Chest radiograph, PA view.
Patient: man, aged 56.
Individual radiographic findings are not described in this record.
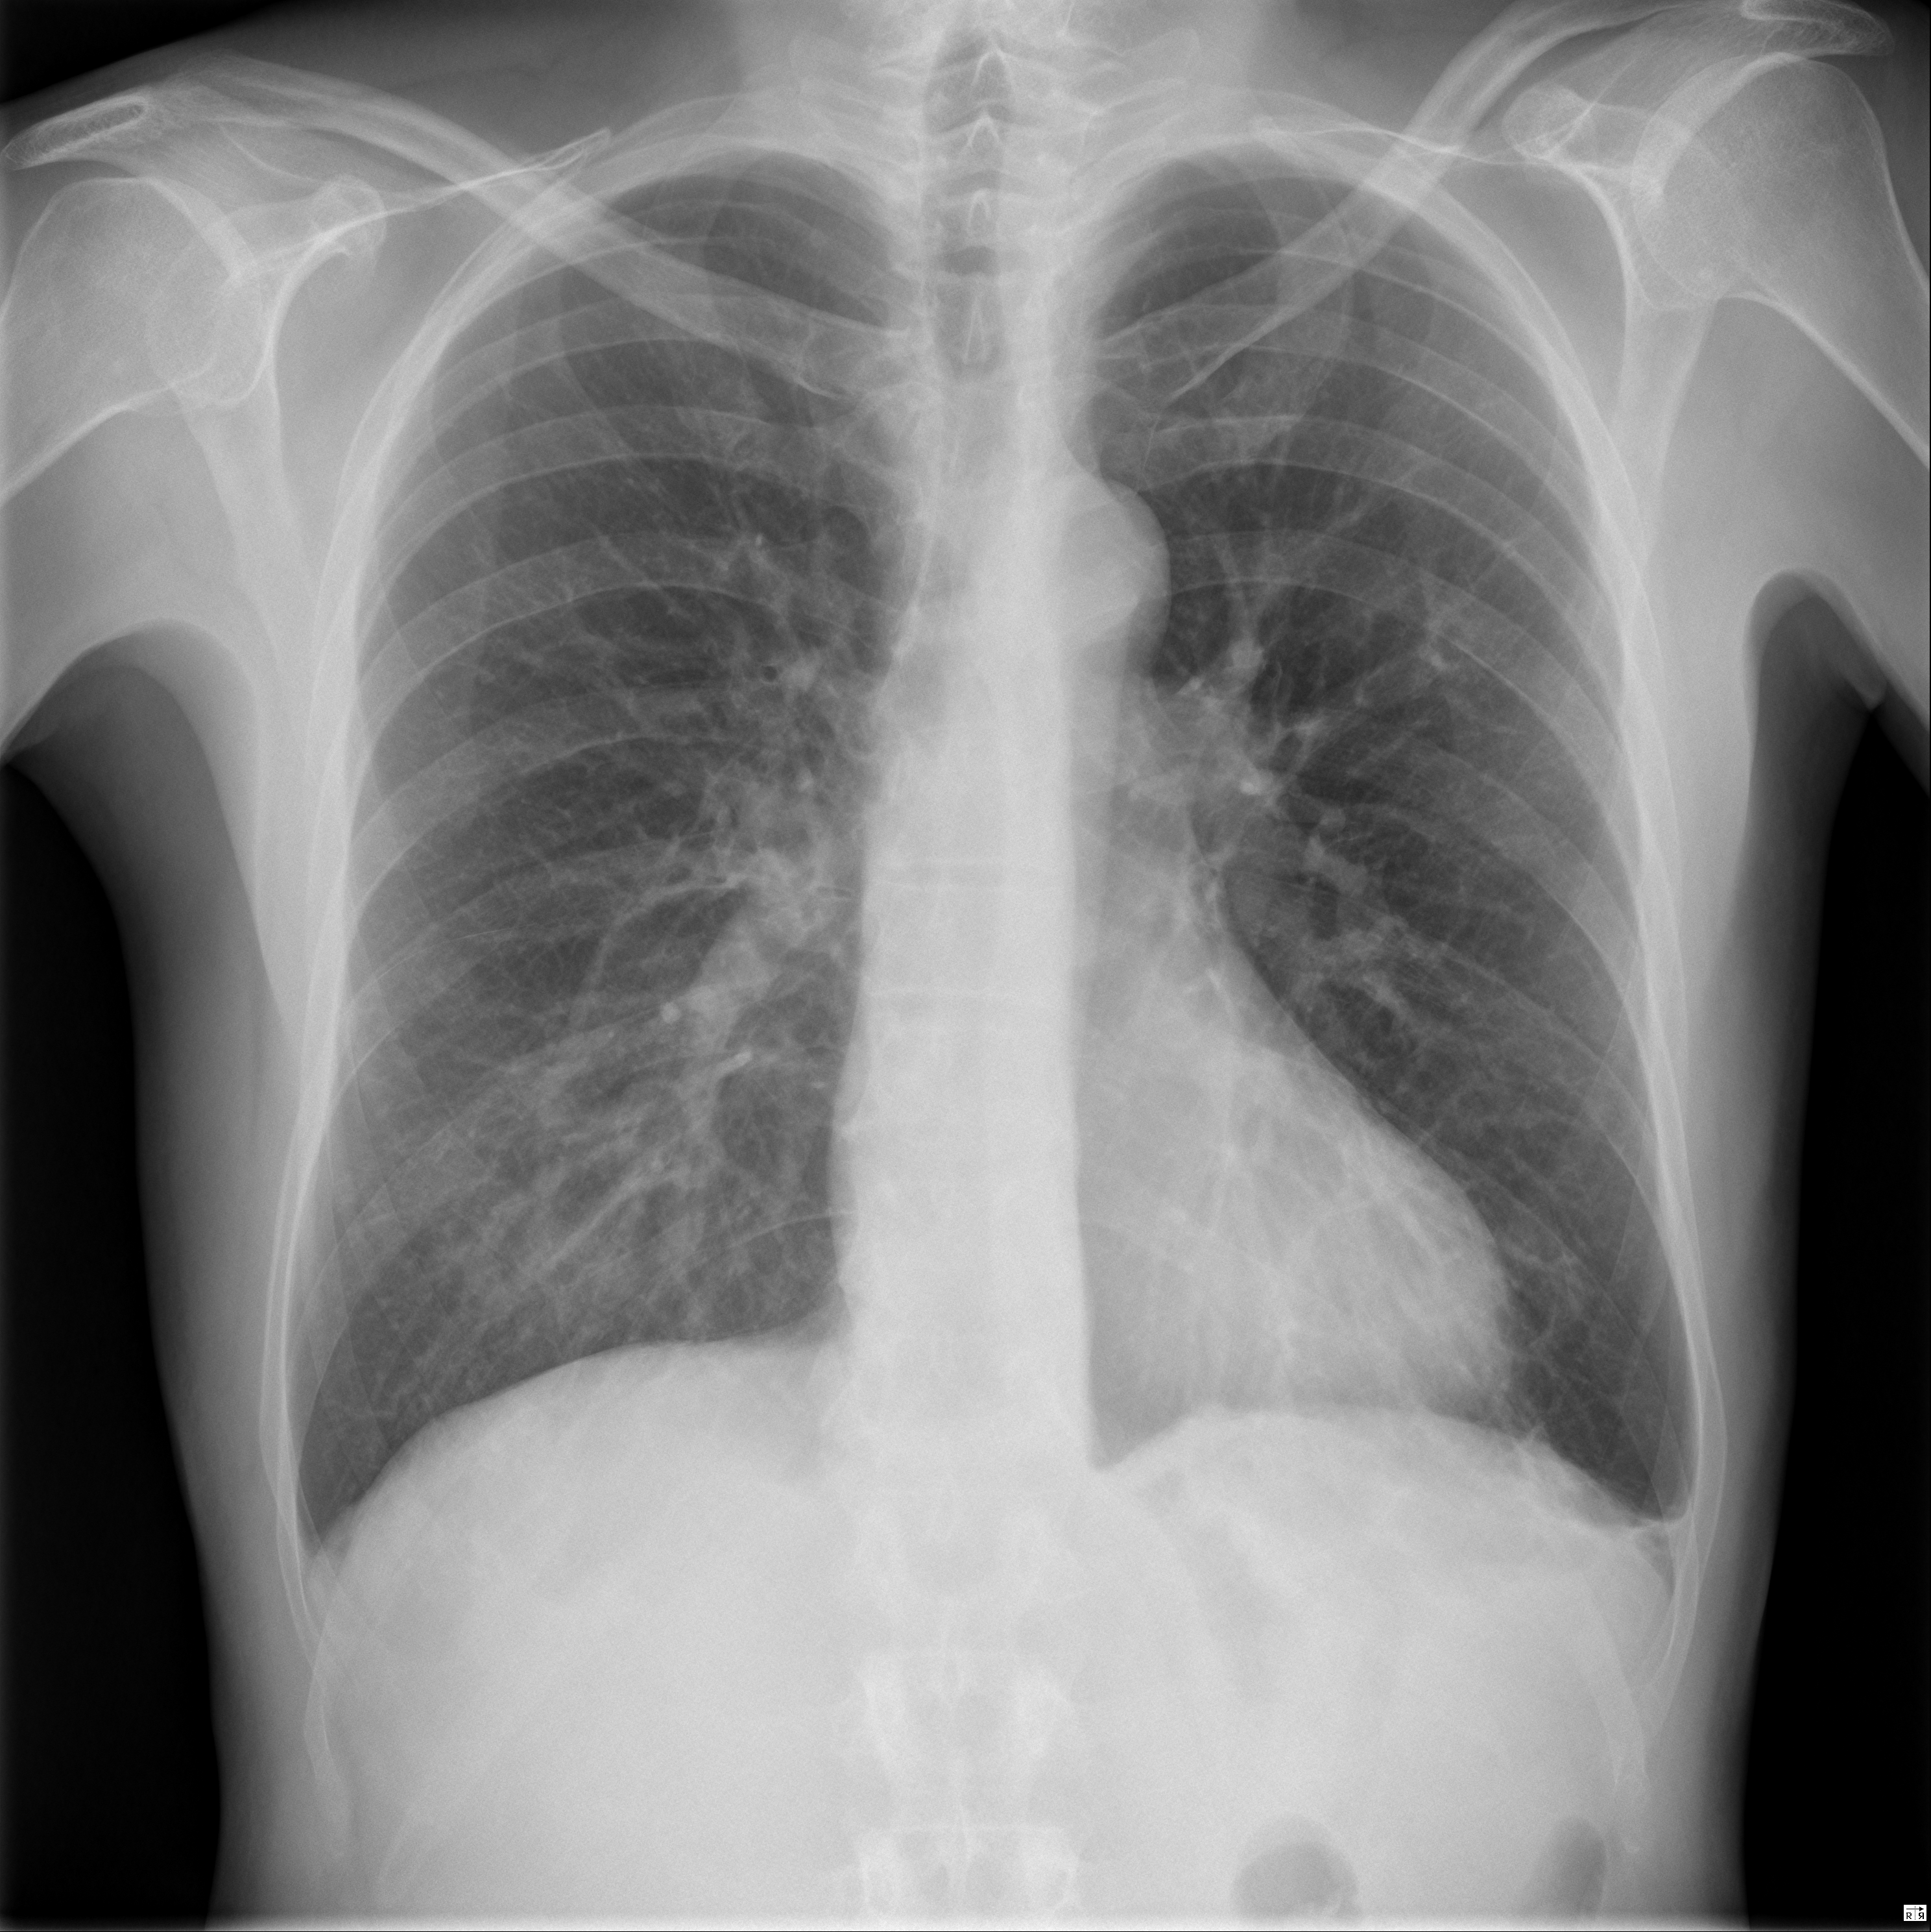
The nasopharyngeal swab was positive for SARS-CoV-2.